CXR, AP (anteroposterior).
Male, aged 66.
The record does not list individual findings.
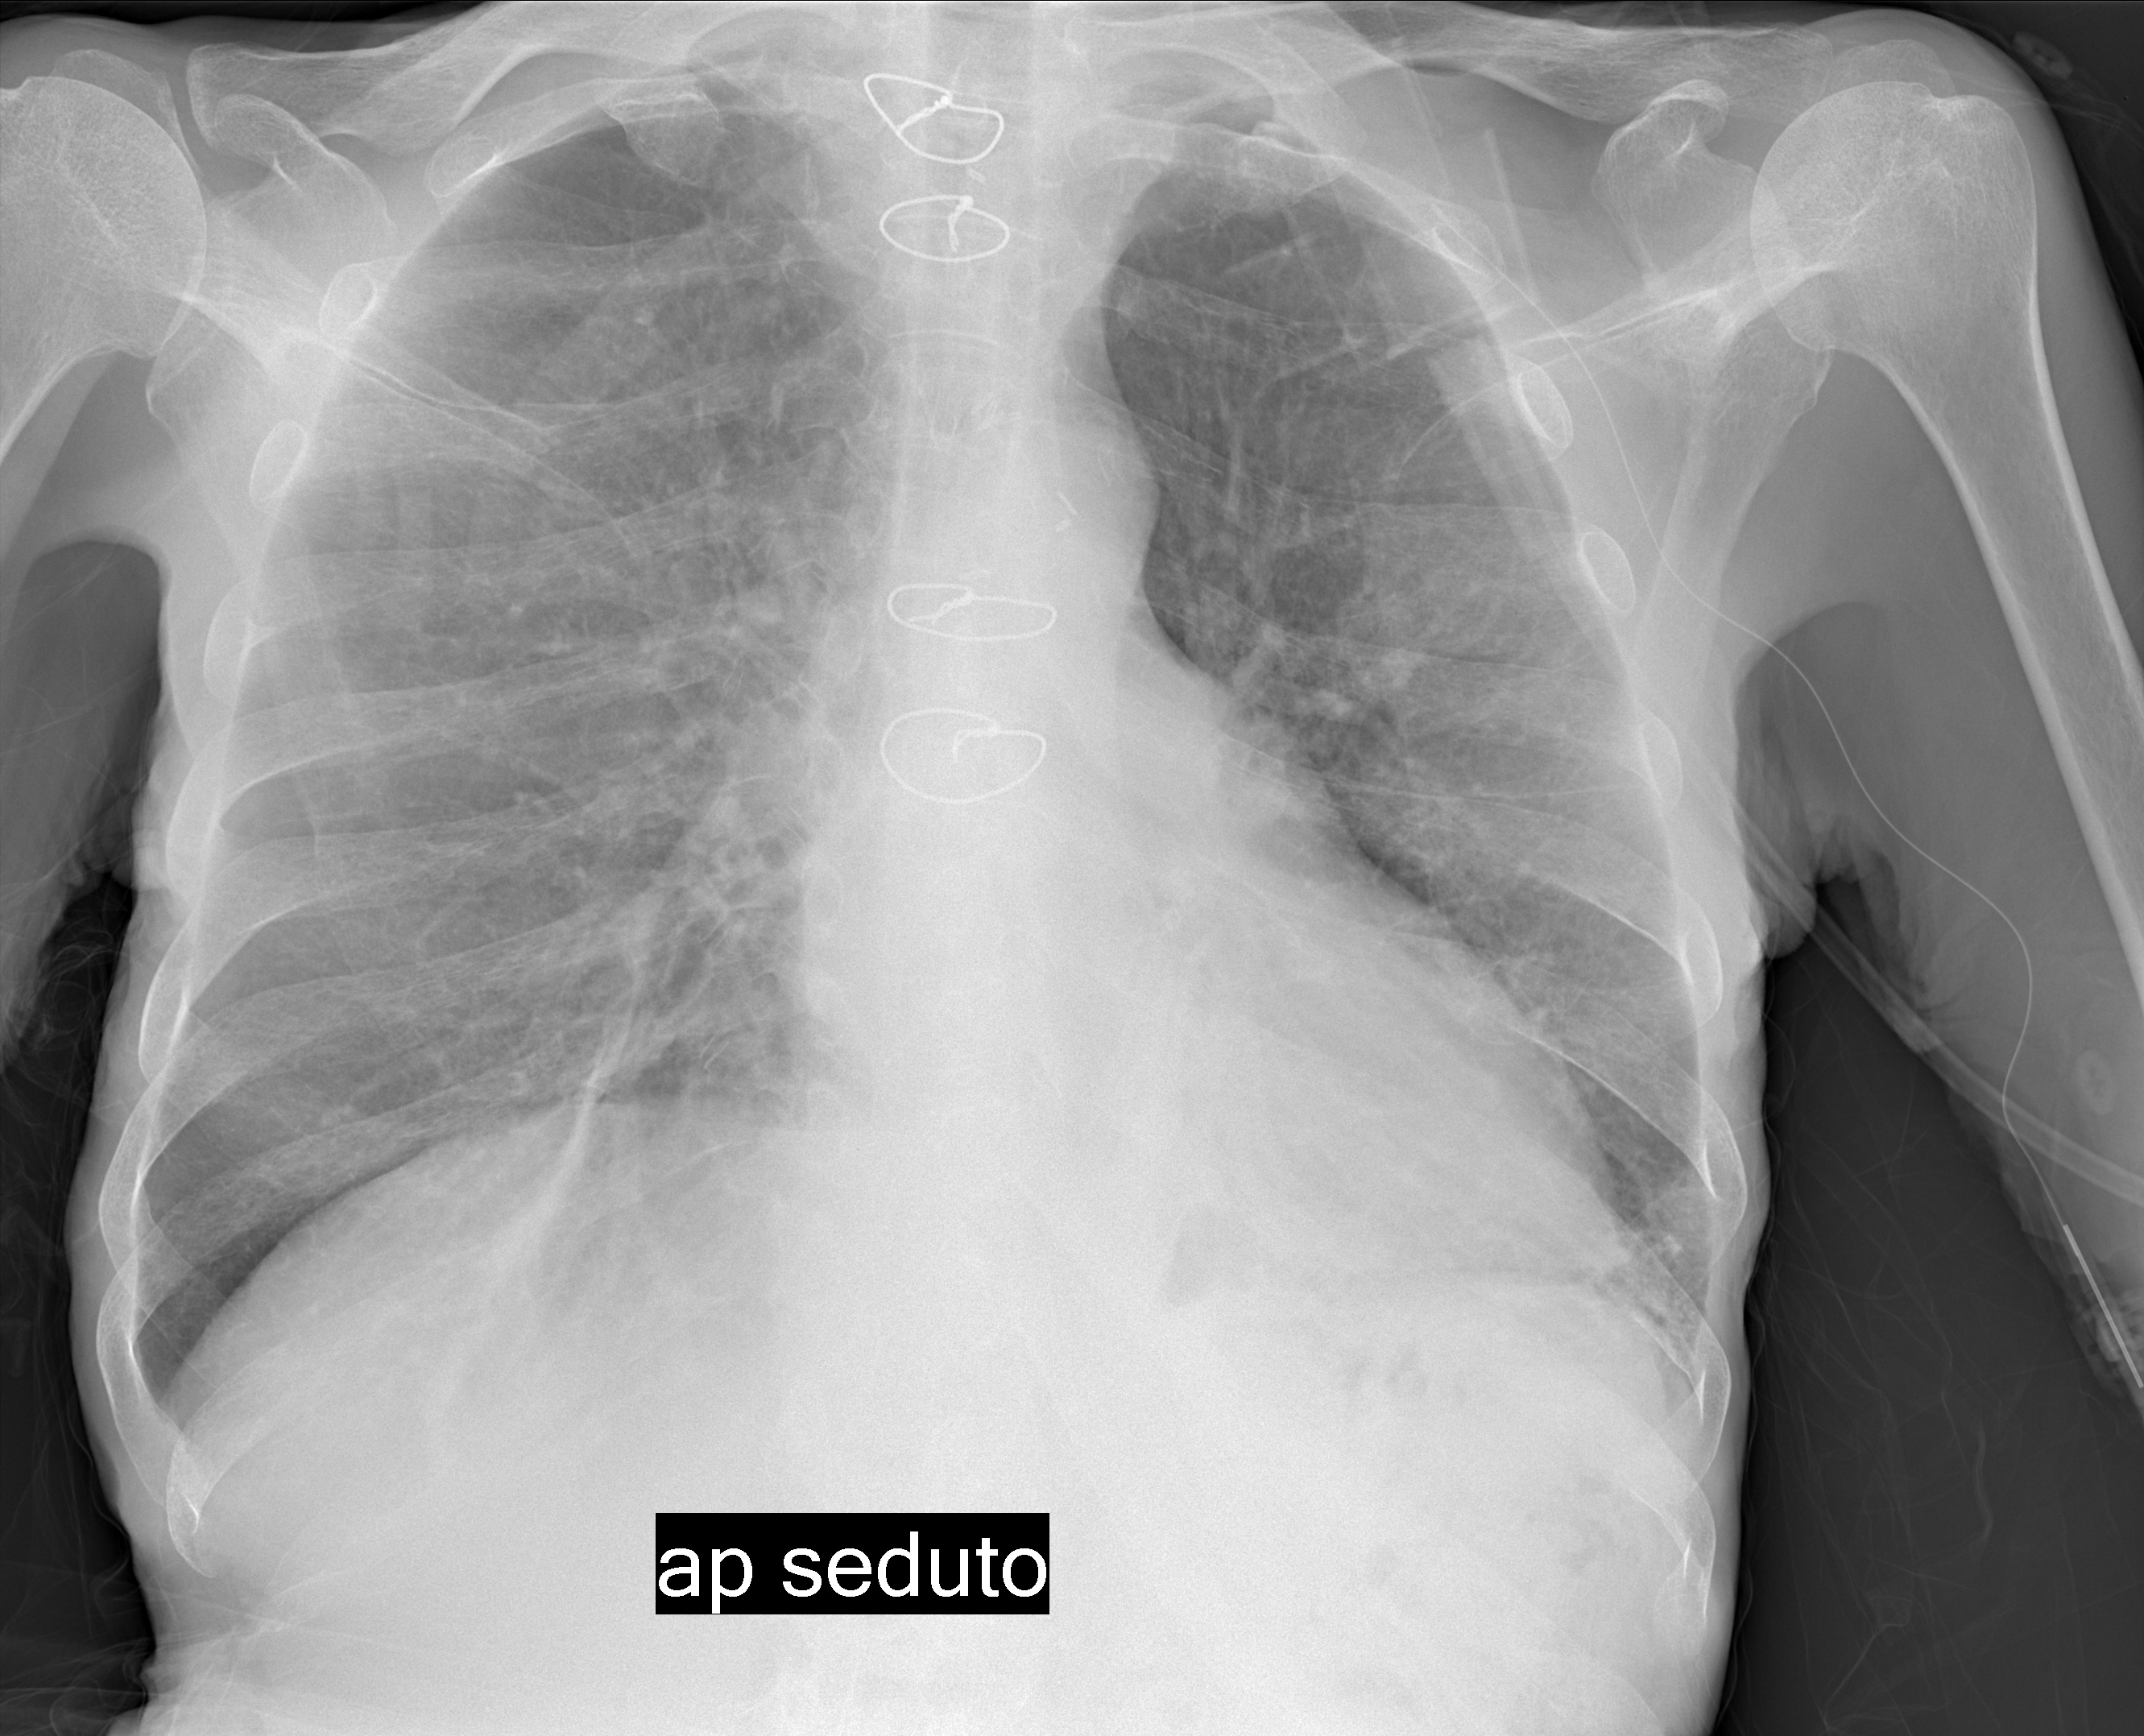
The nasopharyngeal swab was positive for SARS-CoV-2.
Radiologists classed the examination as showing no apparent lung pathology.